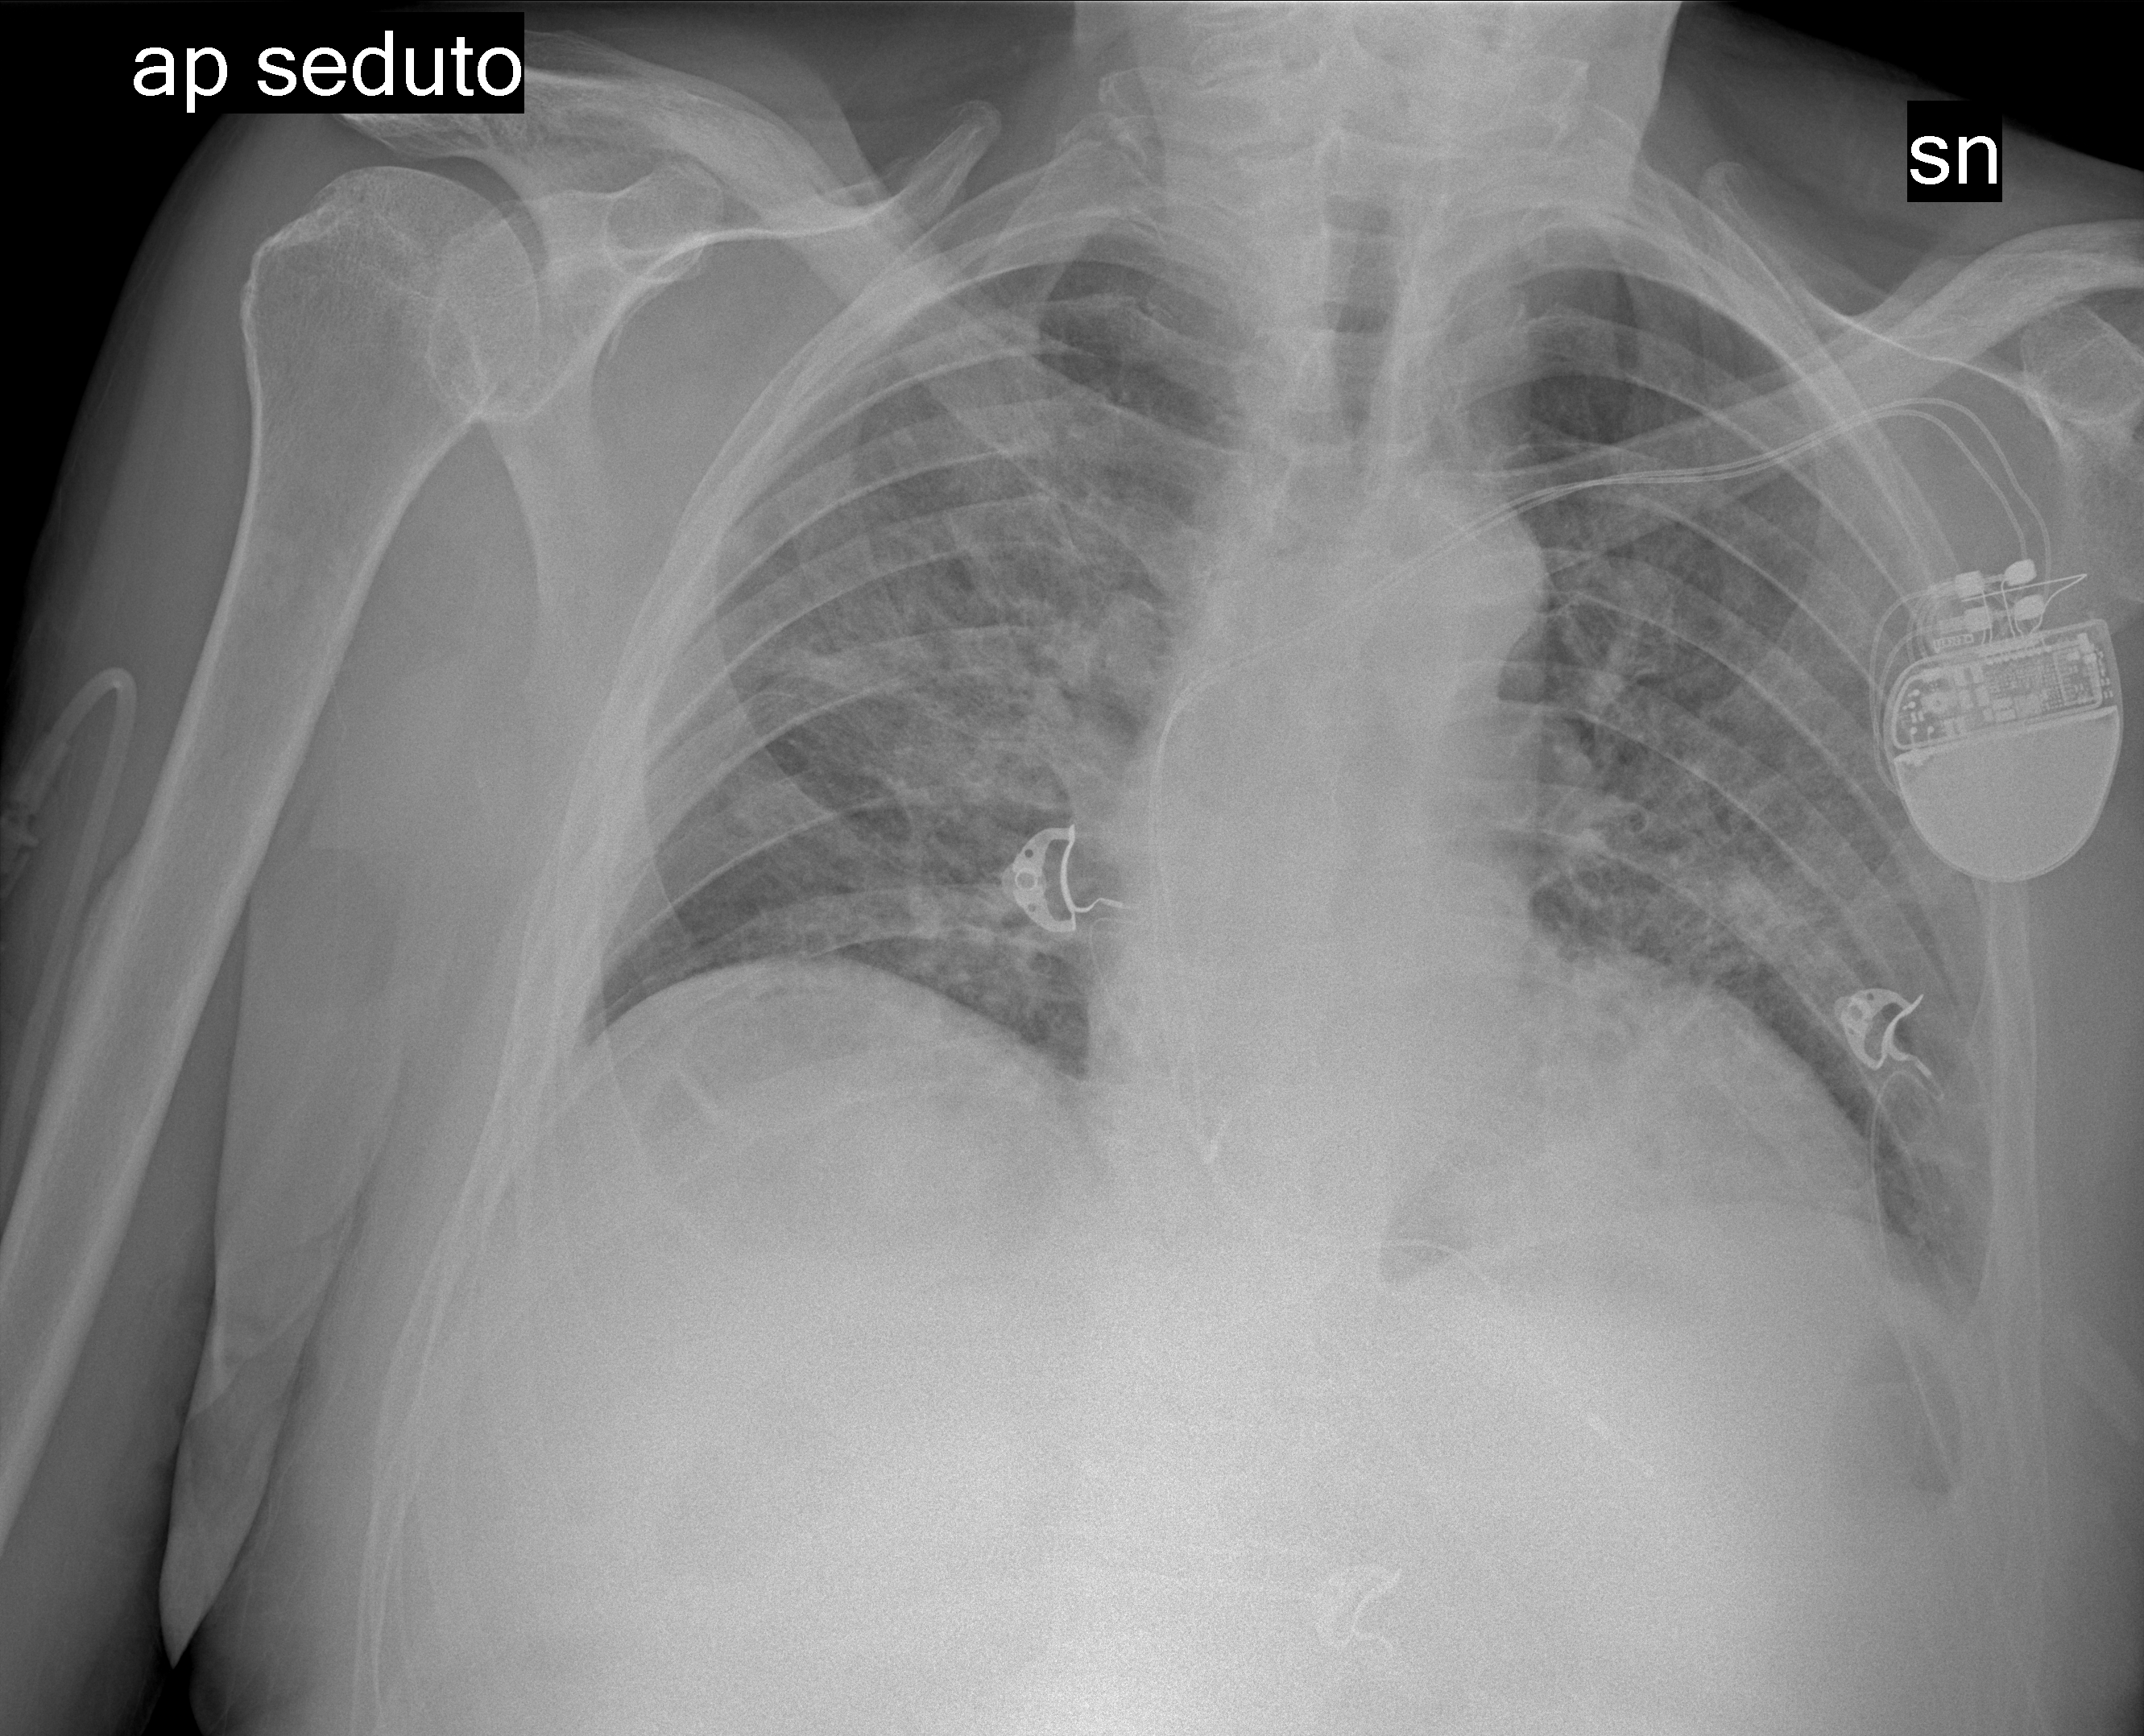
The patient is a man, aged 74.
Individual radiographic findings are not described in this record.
This is a chest radiograph in the AP projection.
LABORATORY (SARS-CoV-2, nasopharyngeal swab):
Positive.
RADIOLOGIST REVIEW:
Radiological finding recorded.